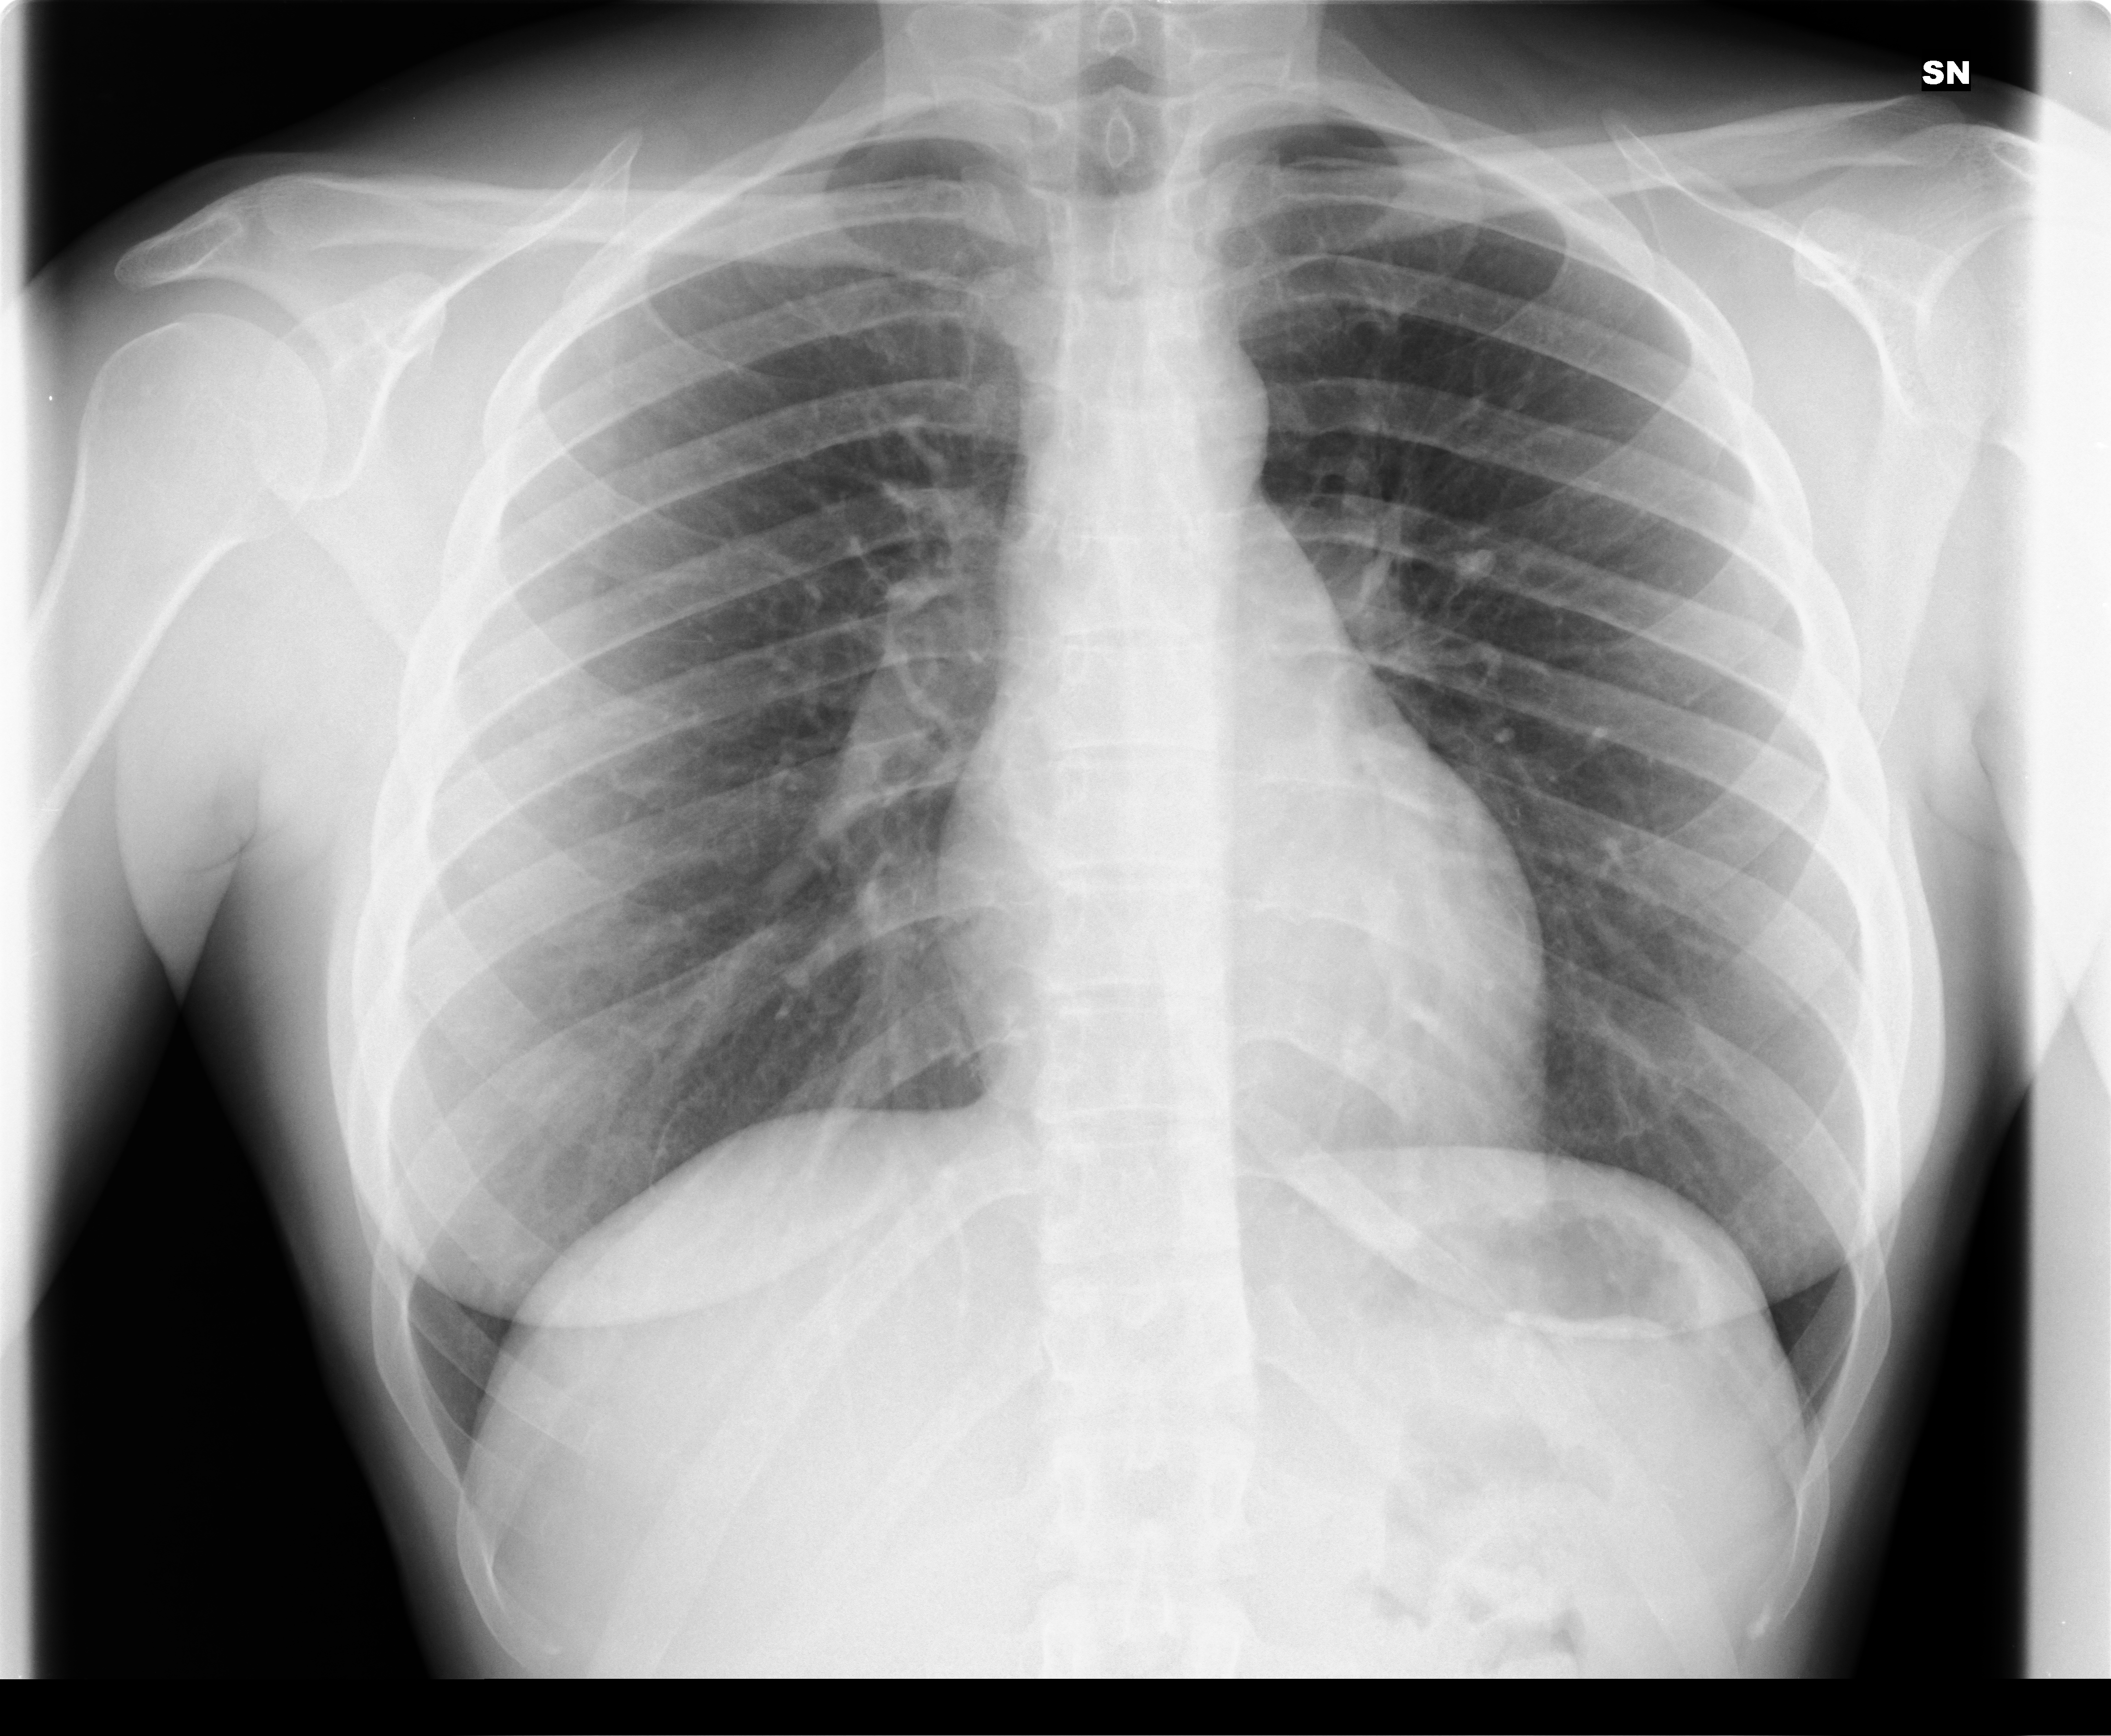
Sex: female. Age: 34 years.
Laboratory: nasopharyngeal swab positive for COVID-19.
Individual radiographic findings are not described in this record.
Examination: chest radiograph.
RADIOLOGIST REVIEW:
No apparent lung abnormality.